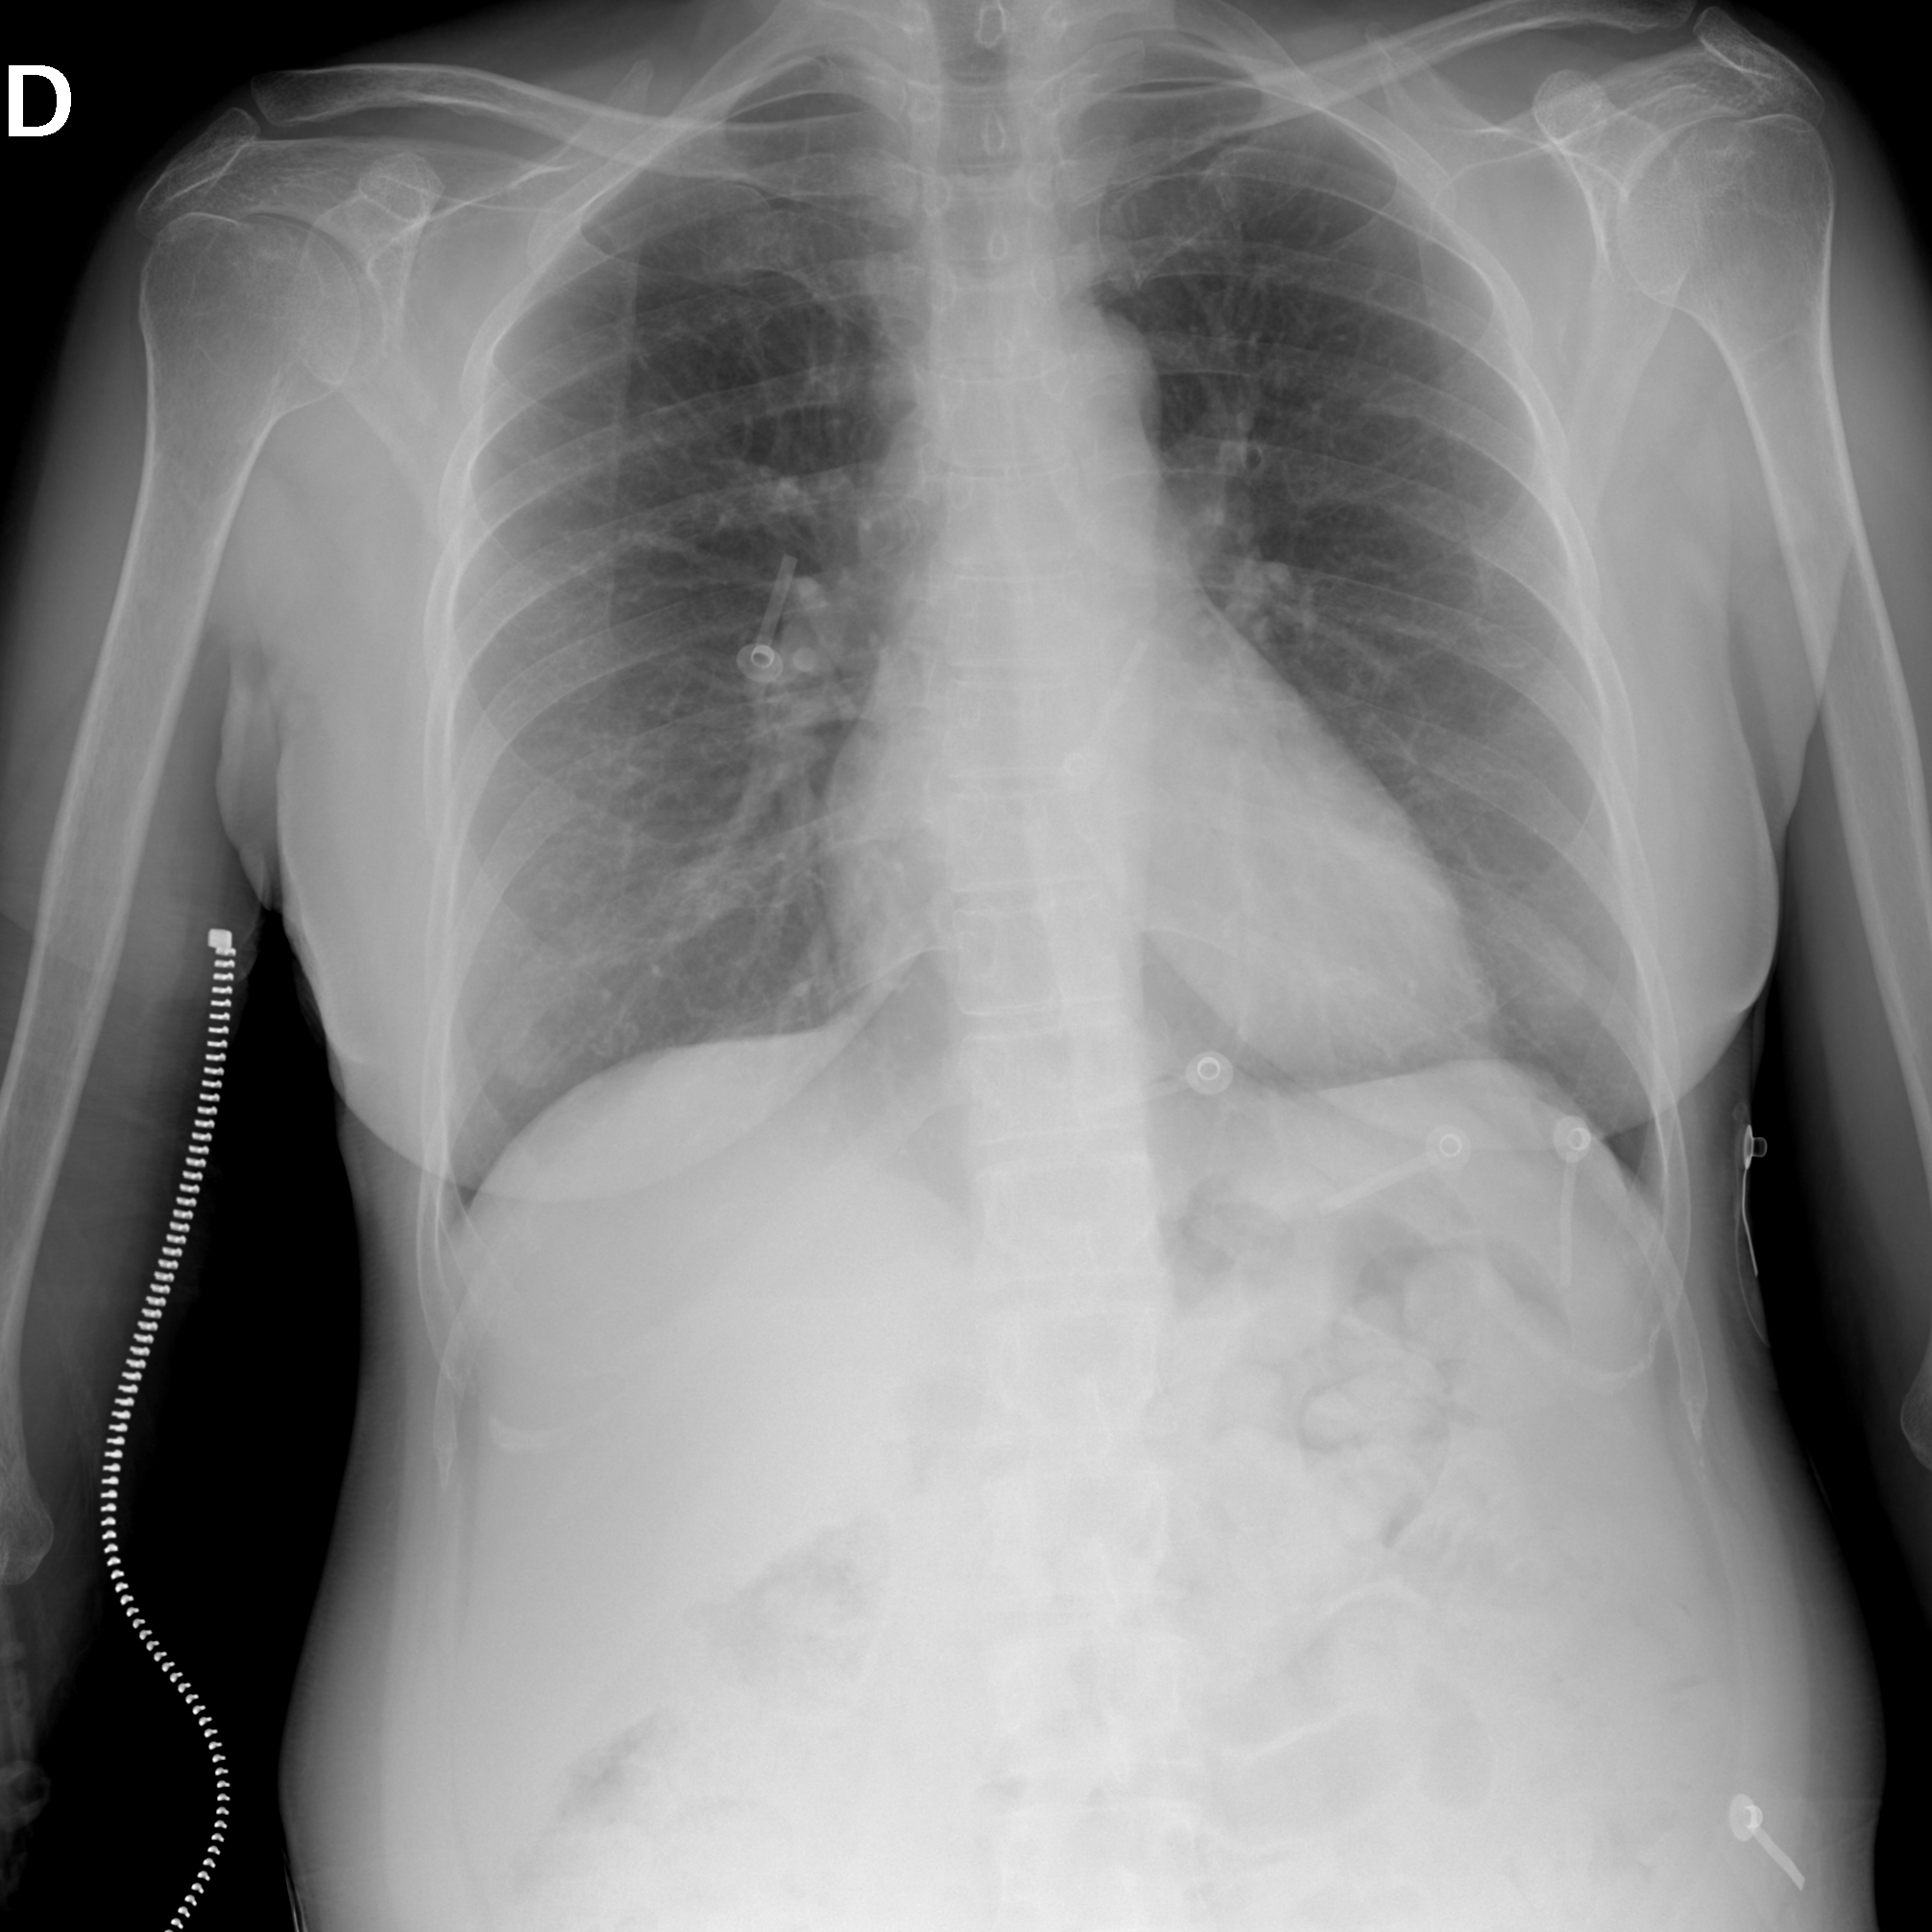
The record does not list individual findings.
{
  "exam": "chest radiograph",
  "projection": "anteroposterior (AP)",
  "covid19_swab": "positive"
}